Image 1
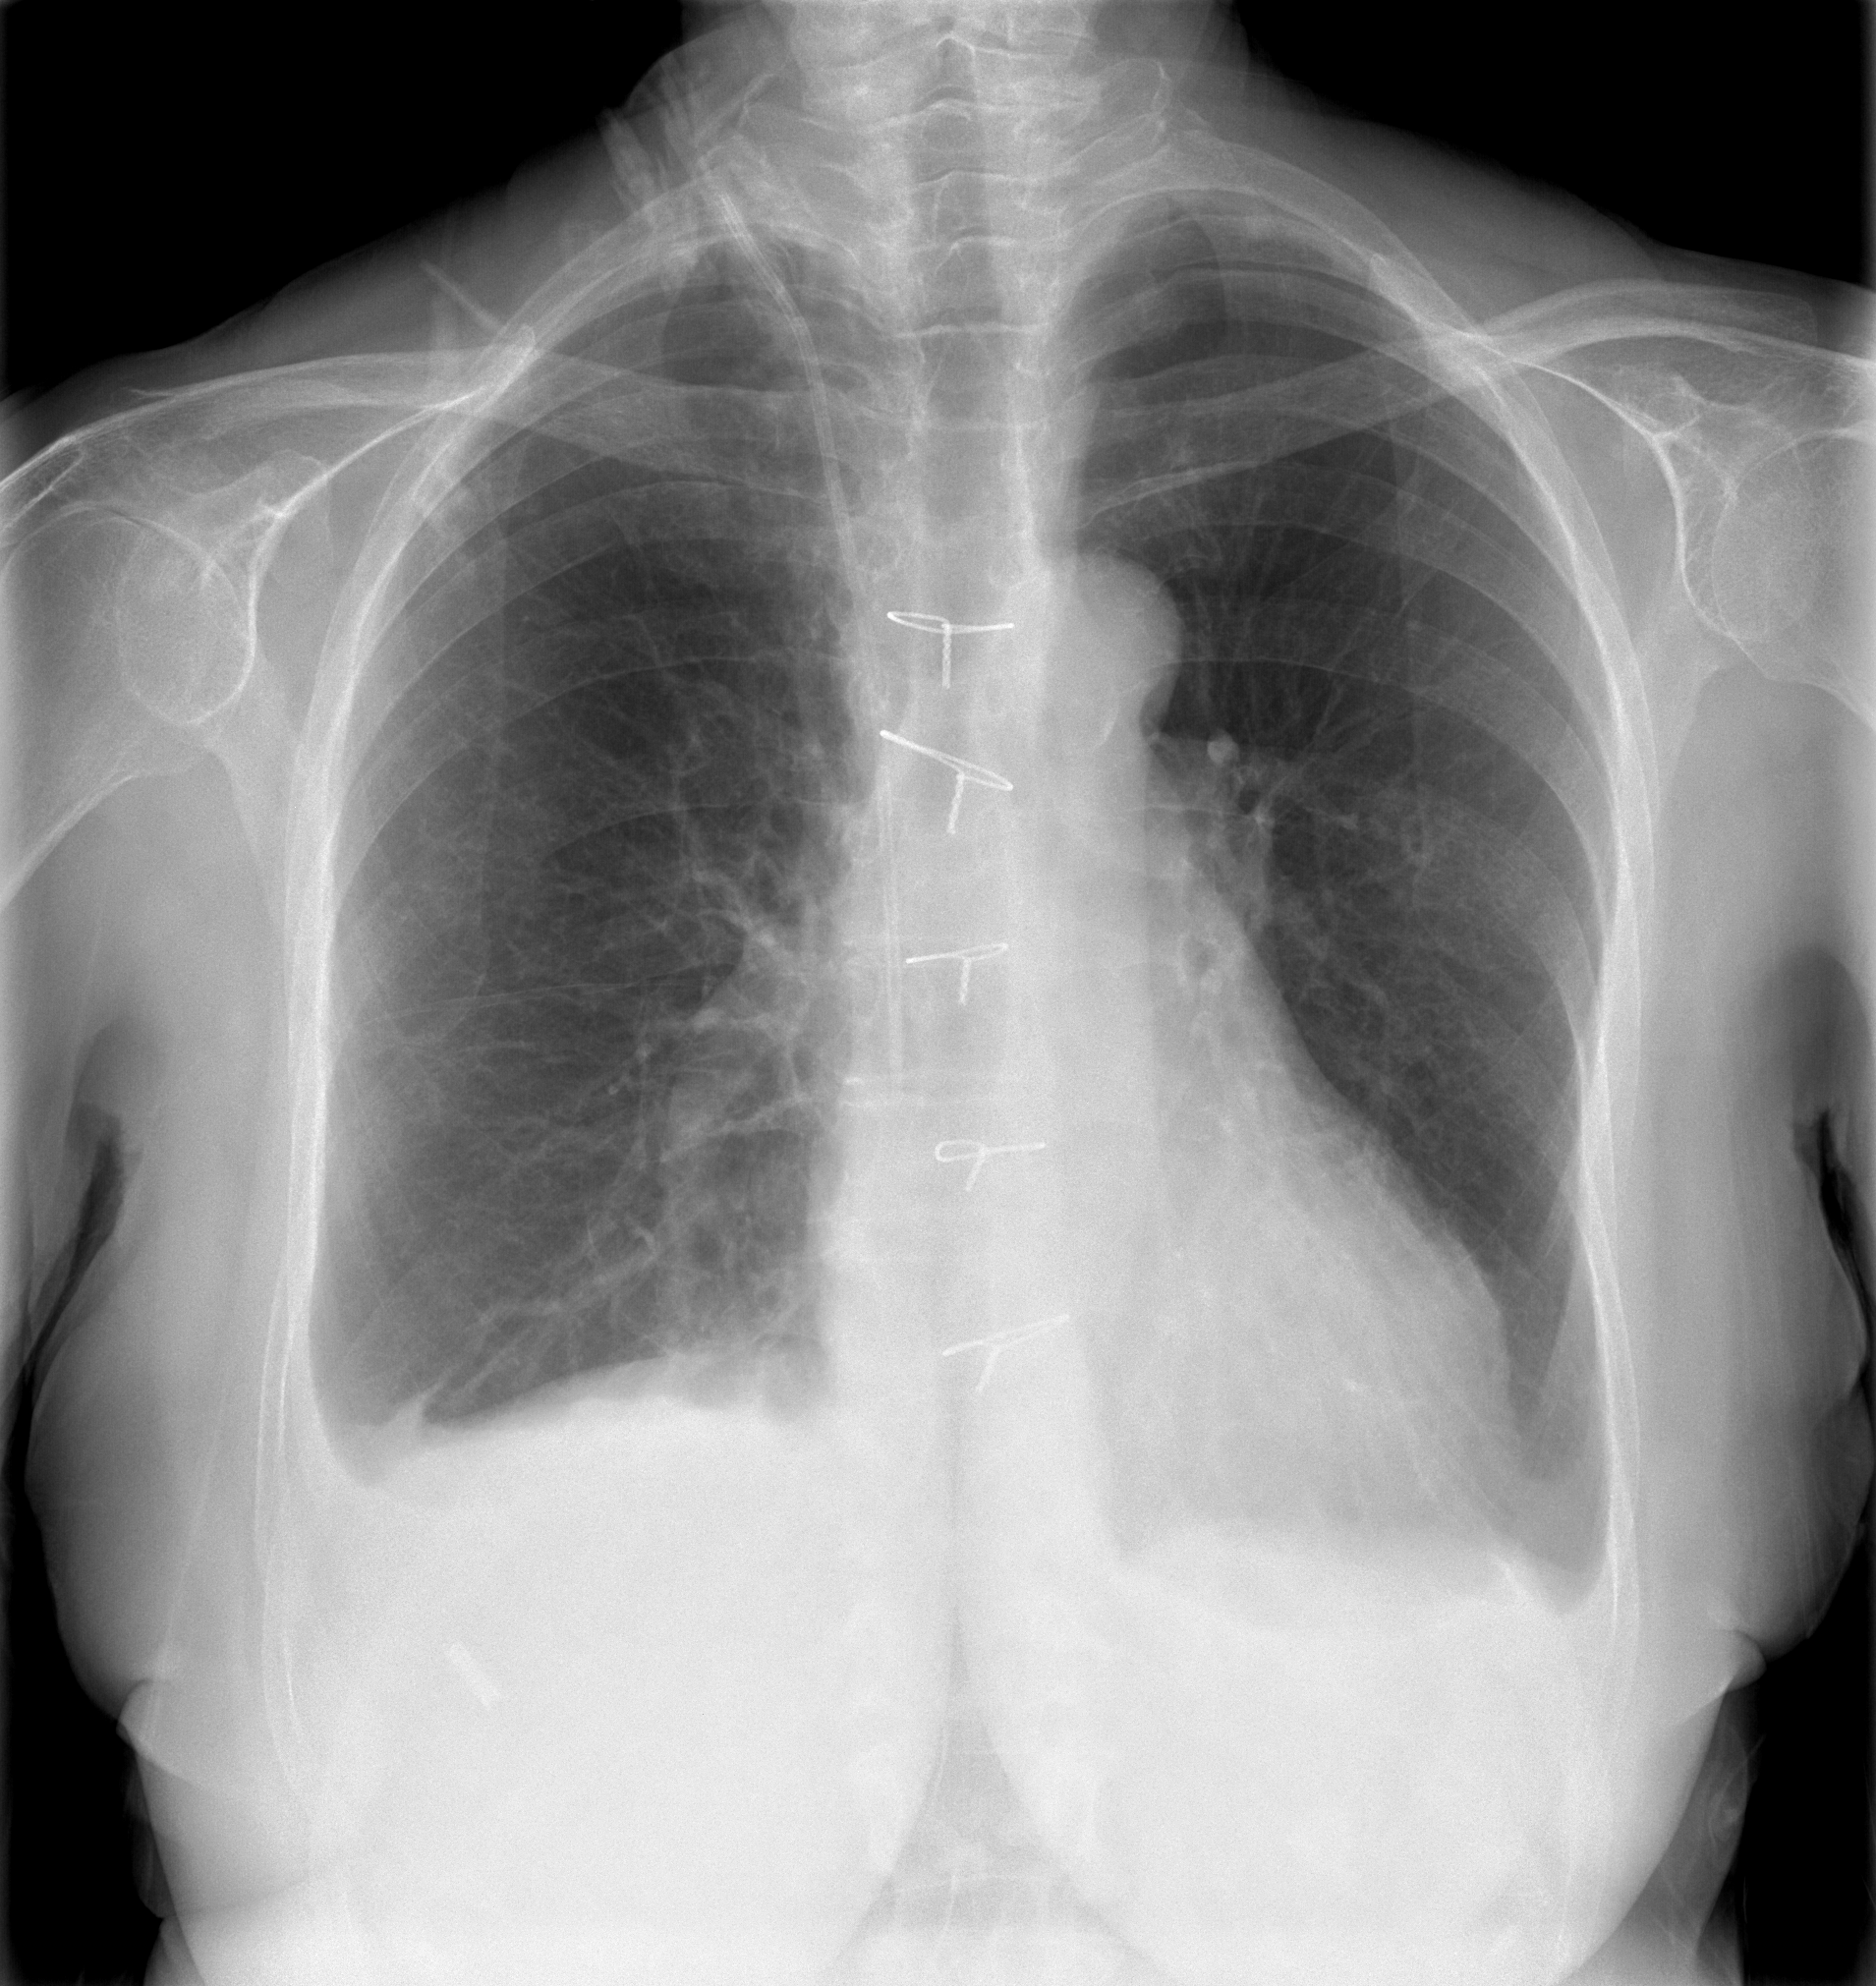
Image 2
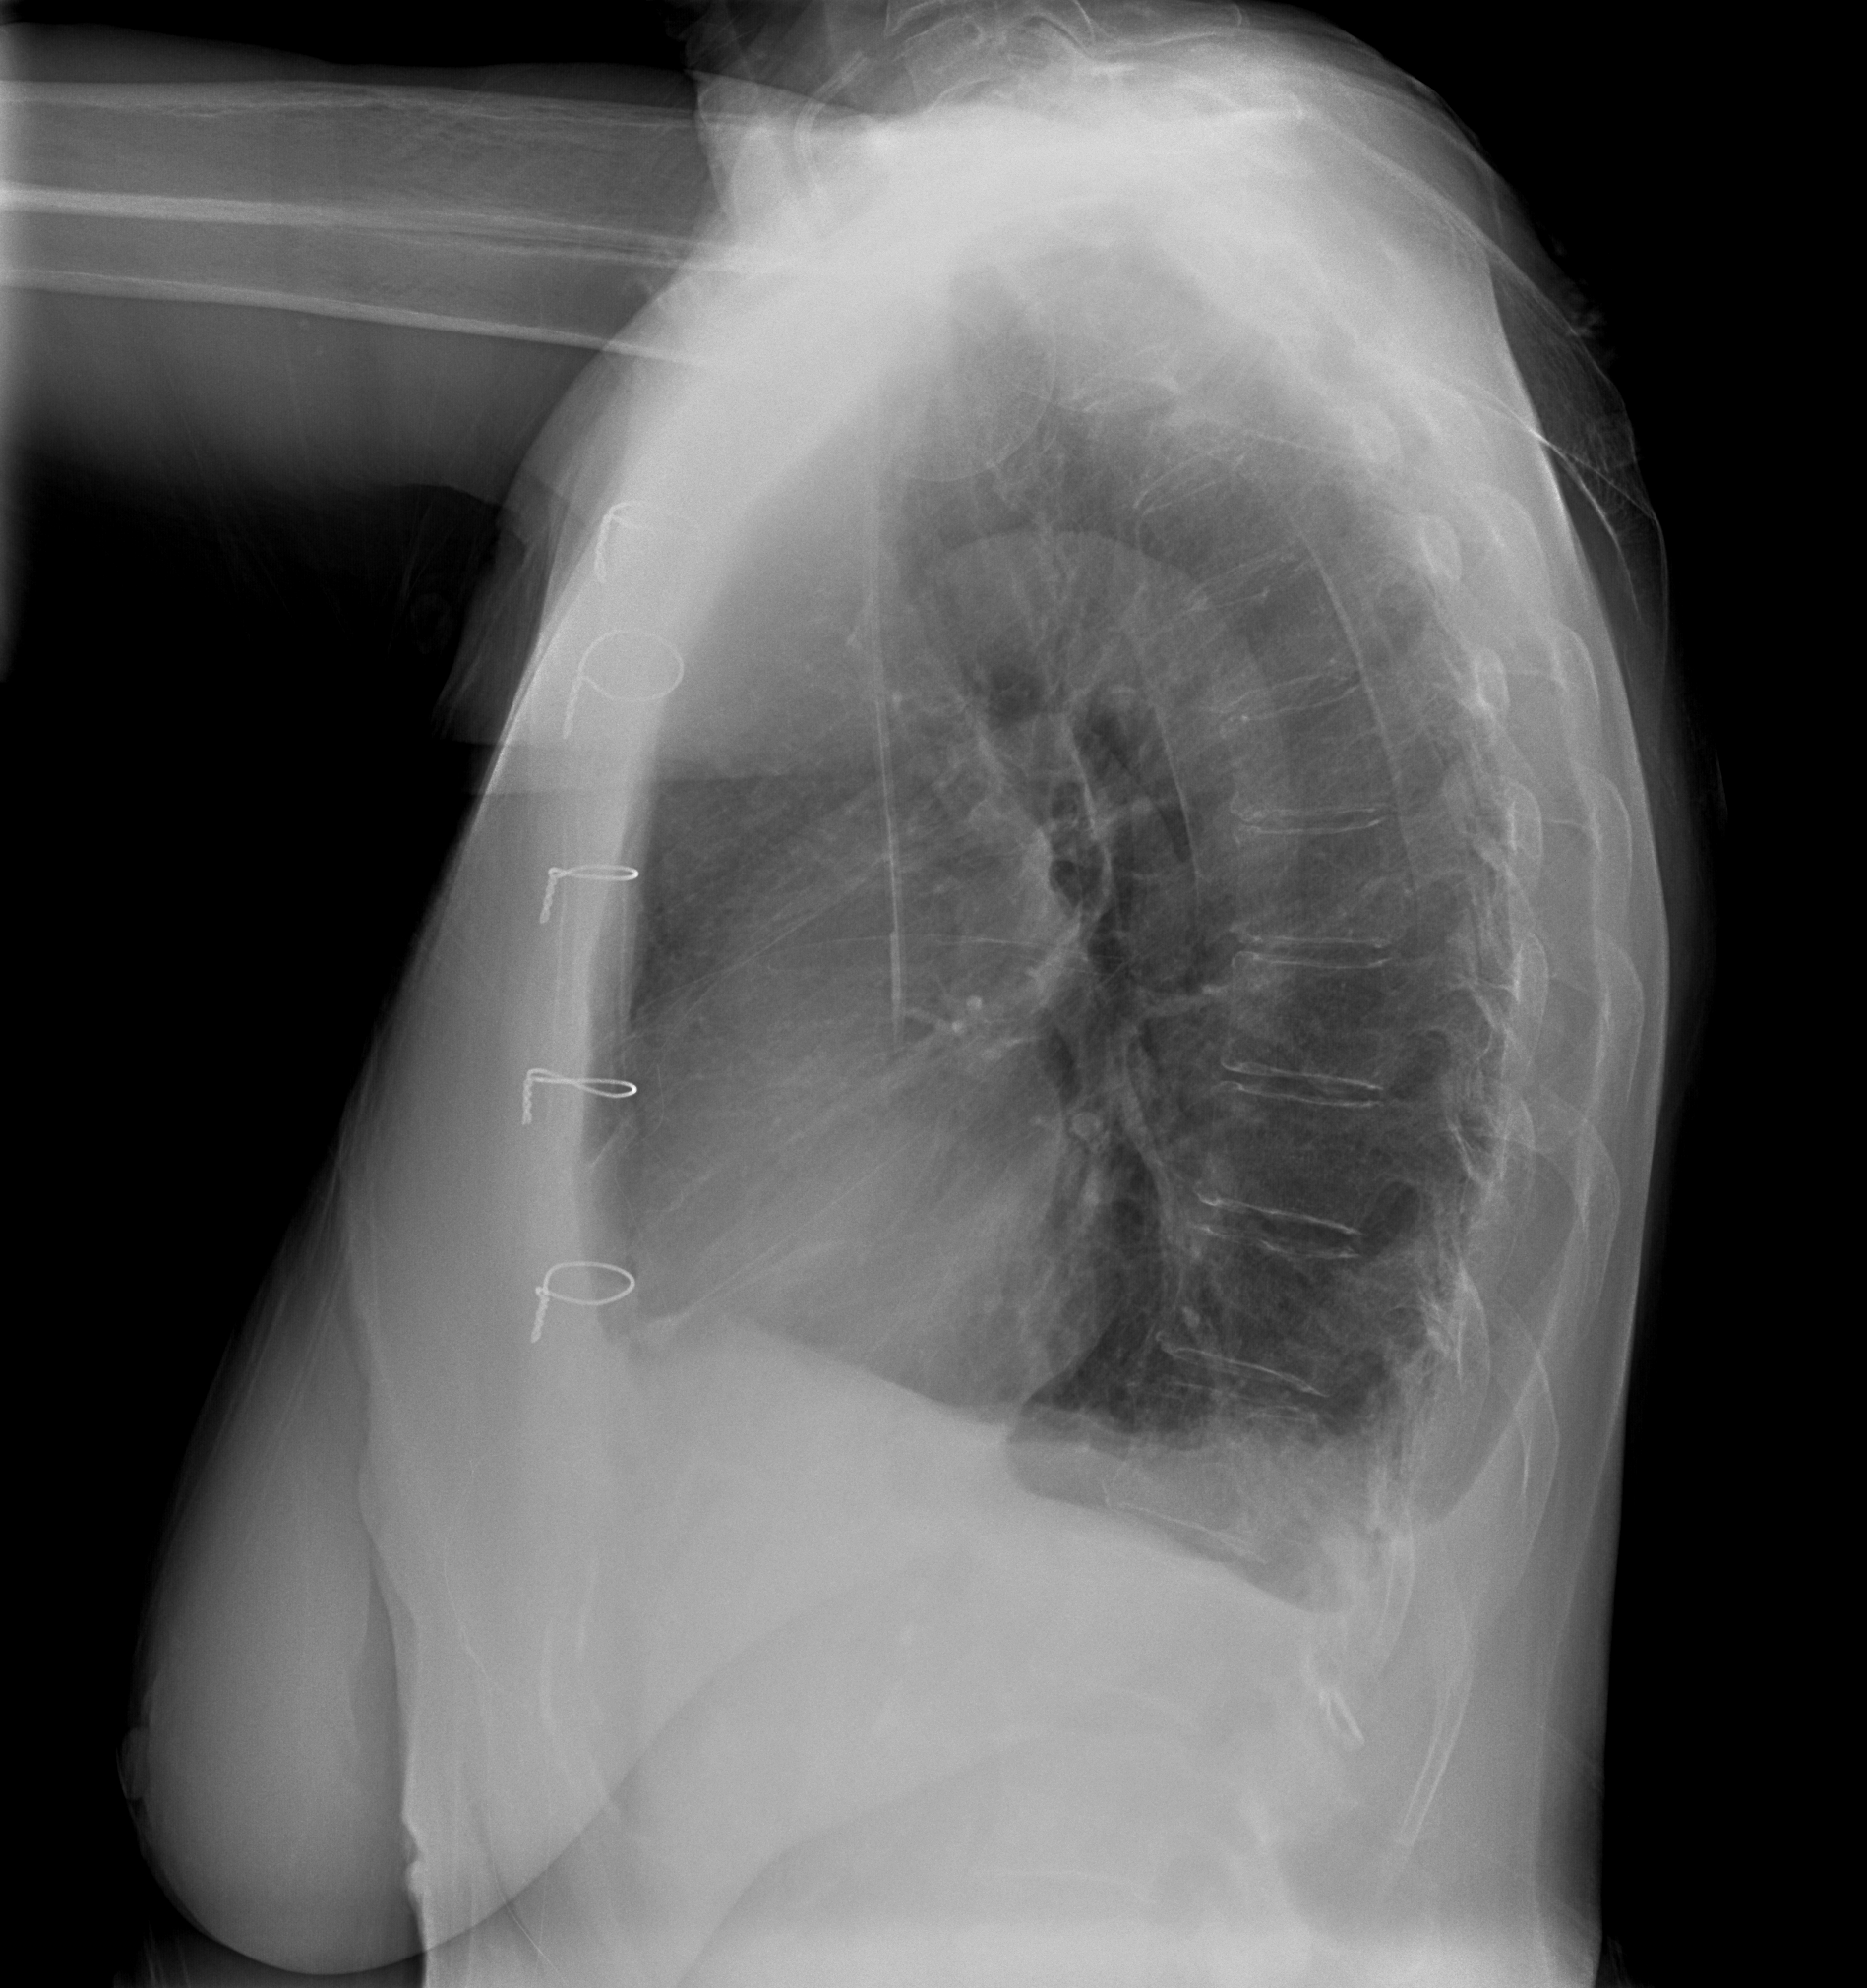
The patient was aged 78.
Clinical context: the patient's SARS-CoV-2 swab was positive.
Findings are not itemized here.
Examination: CXR
Projection: PA (Image 1), lateral (Image 2)
Sex: female
Recorded assessment: abnormal finding present